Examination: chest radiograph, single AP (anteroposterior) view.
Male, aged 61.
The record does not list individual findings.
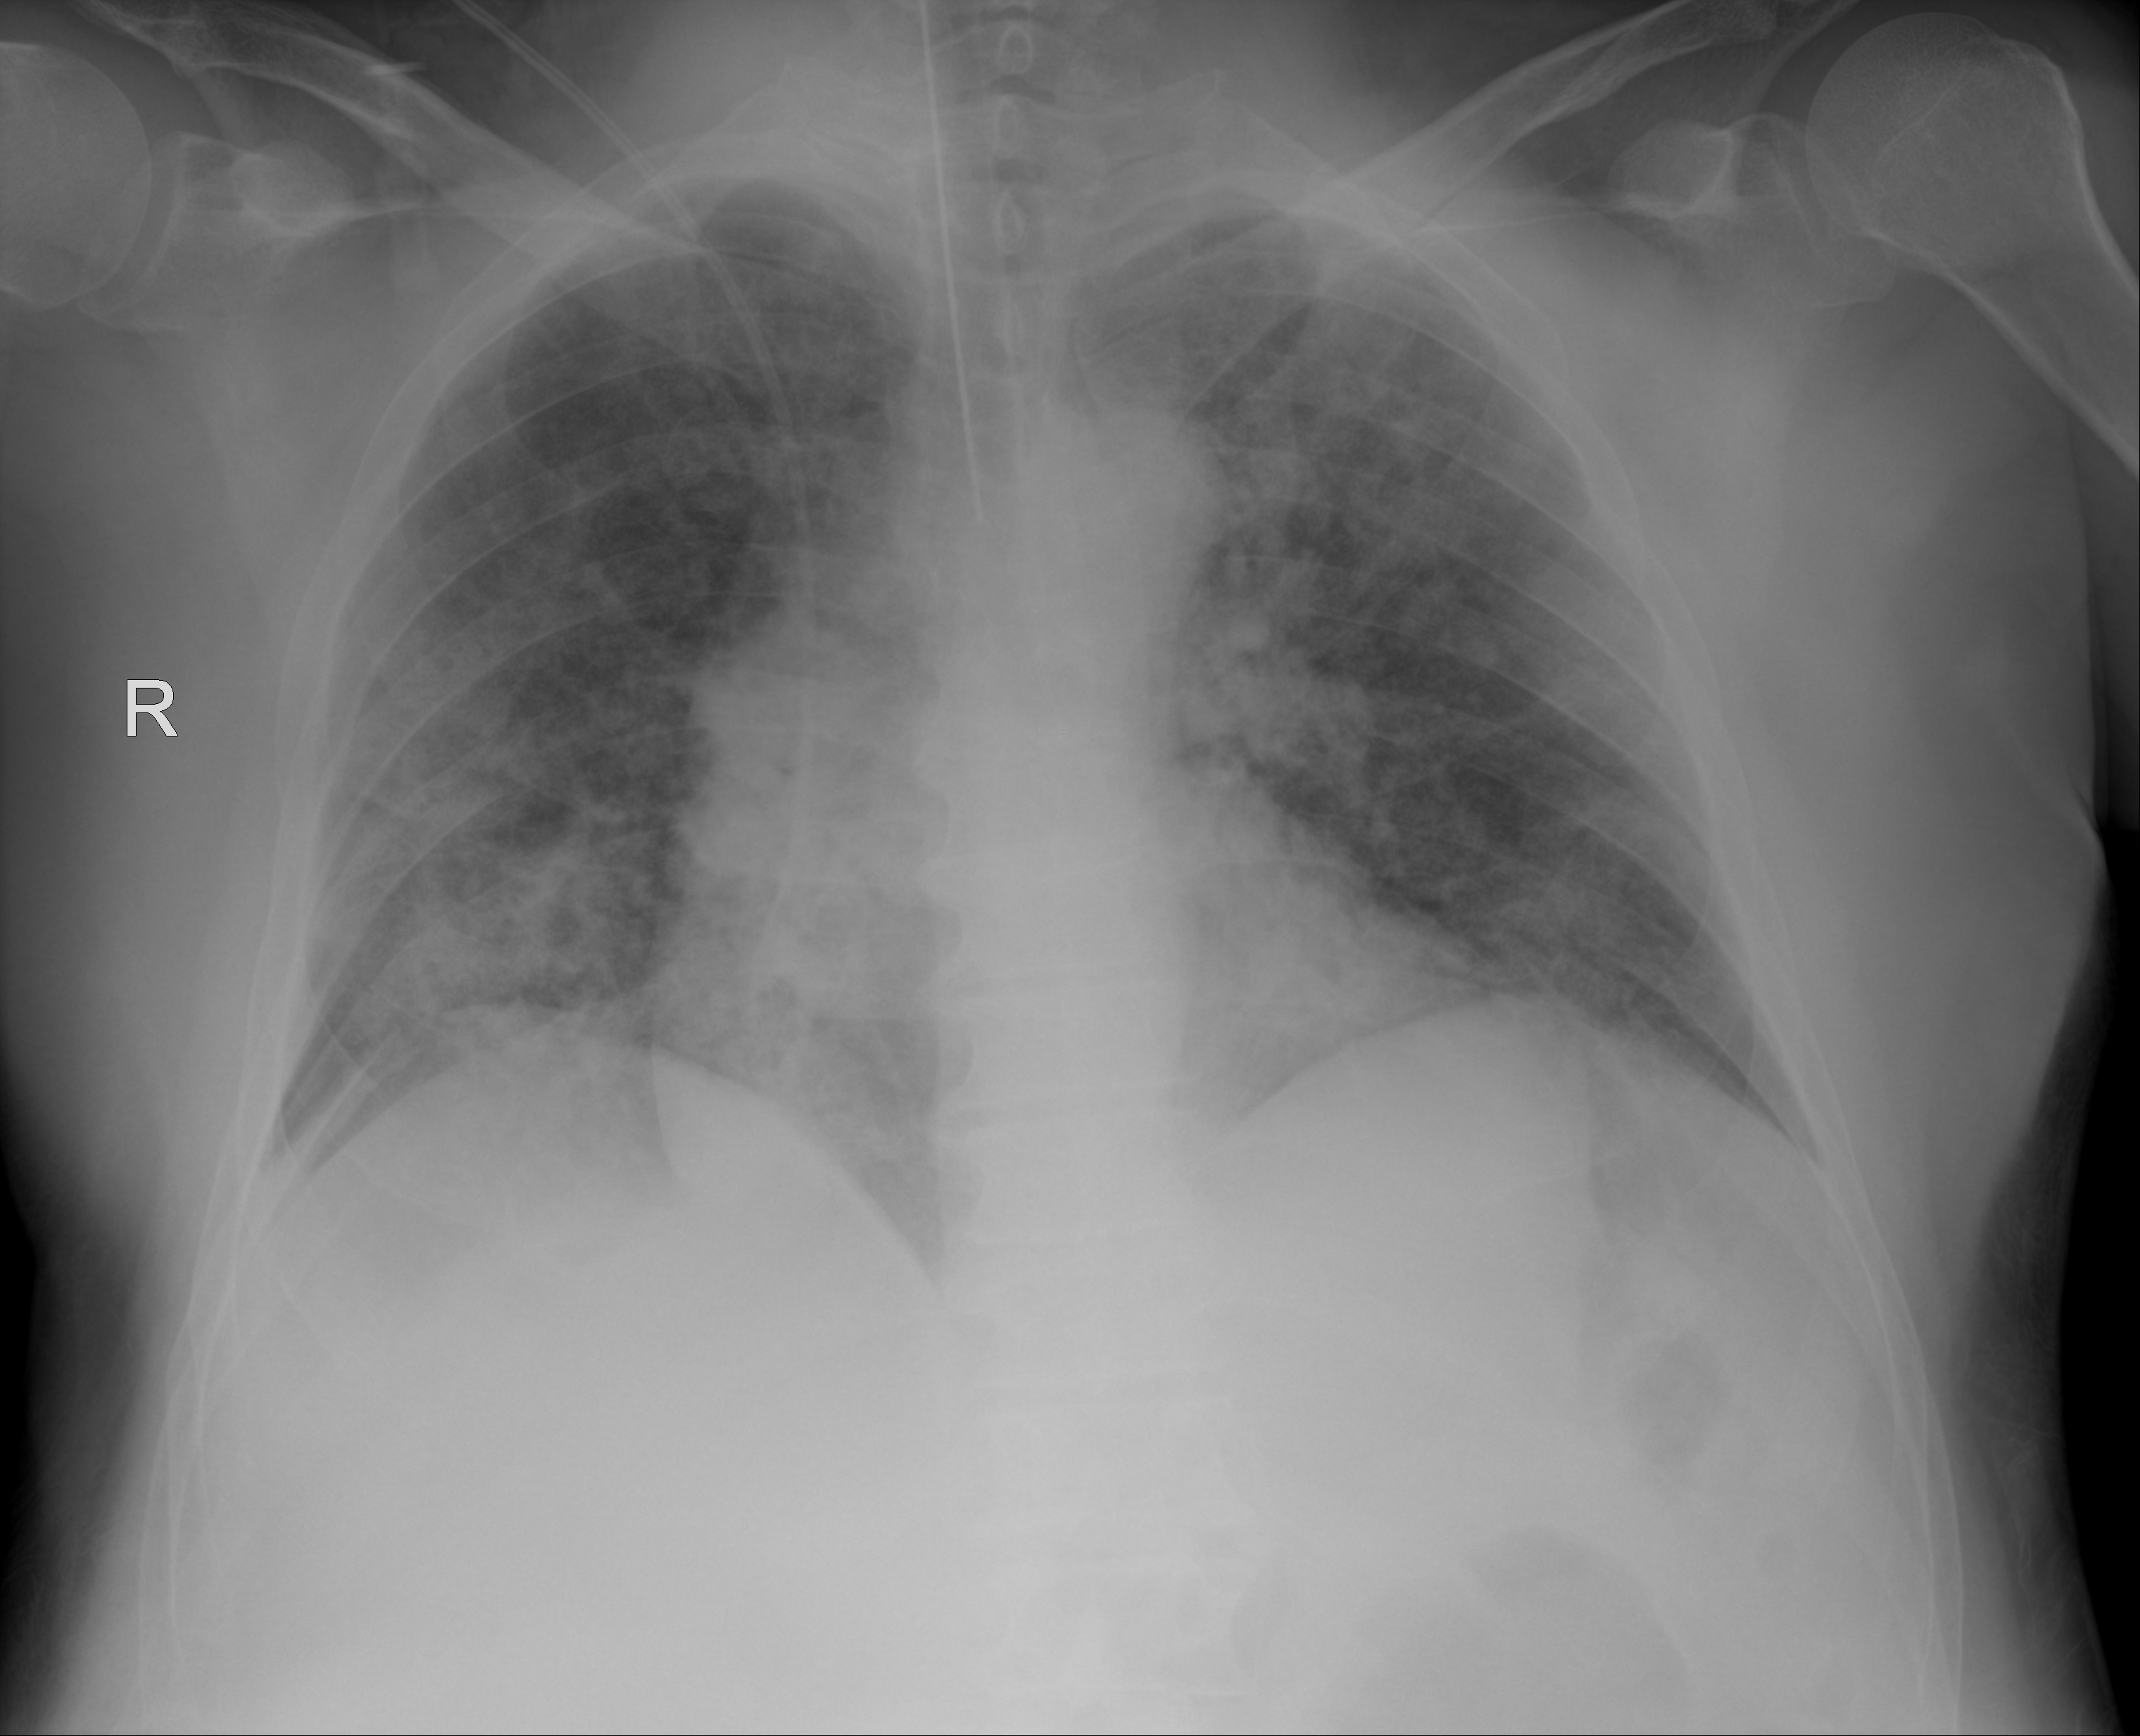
SARS-CoV-2 swab:
Positive (virus detected).